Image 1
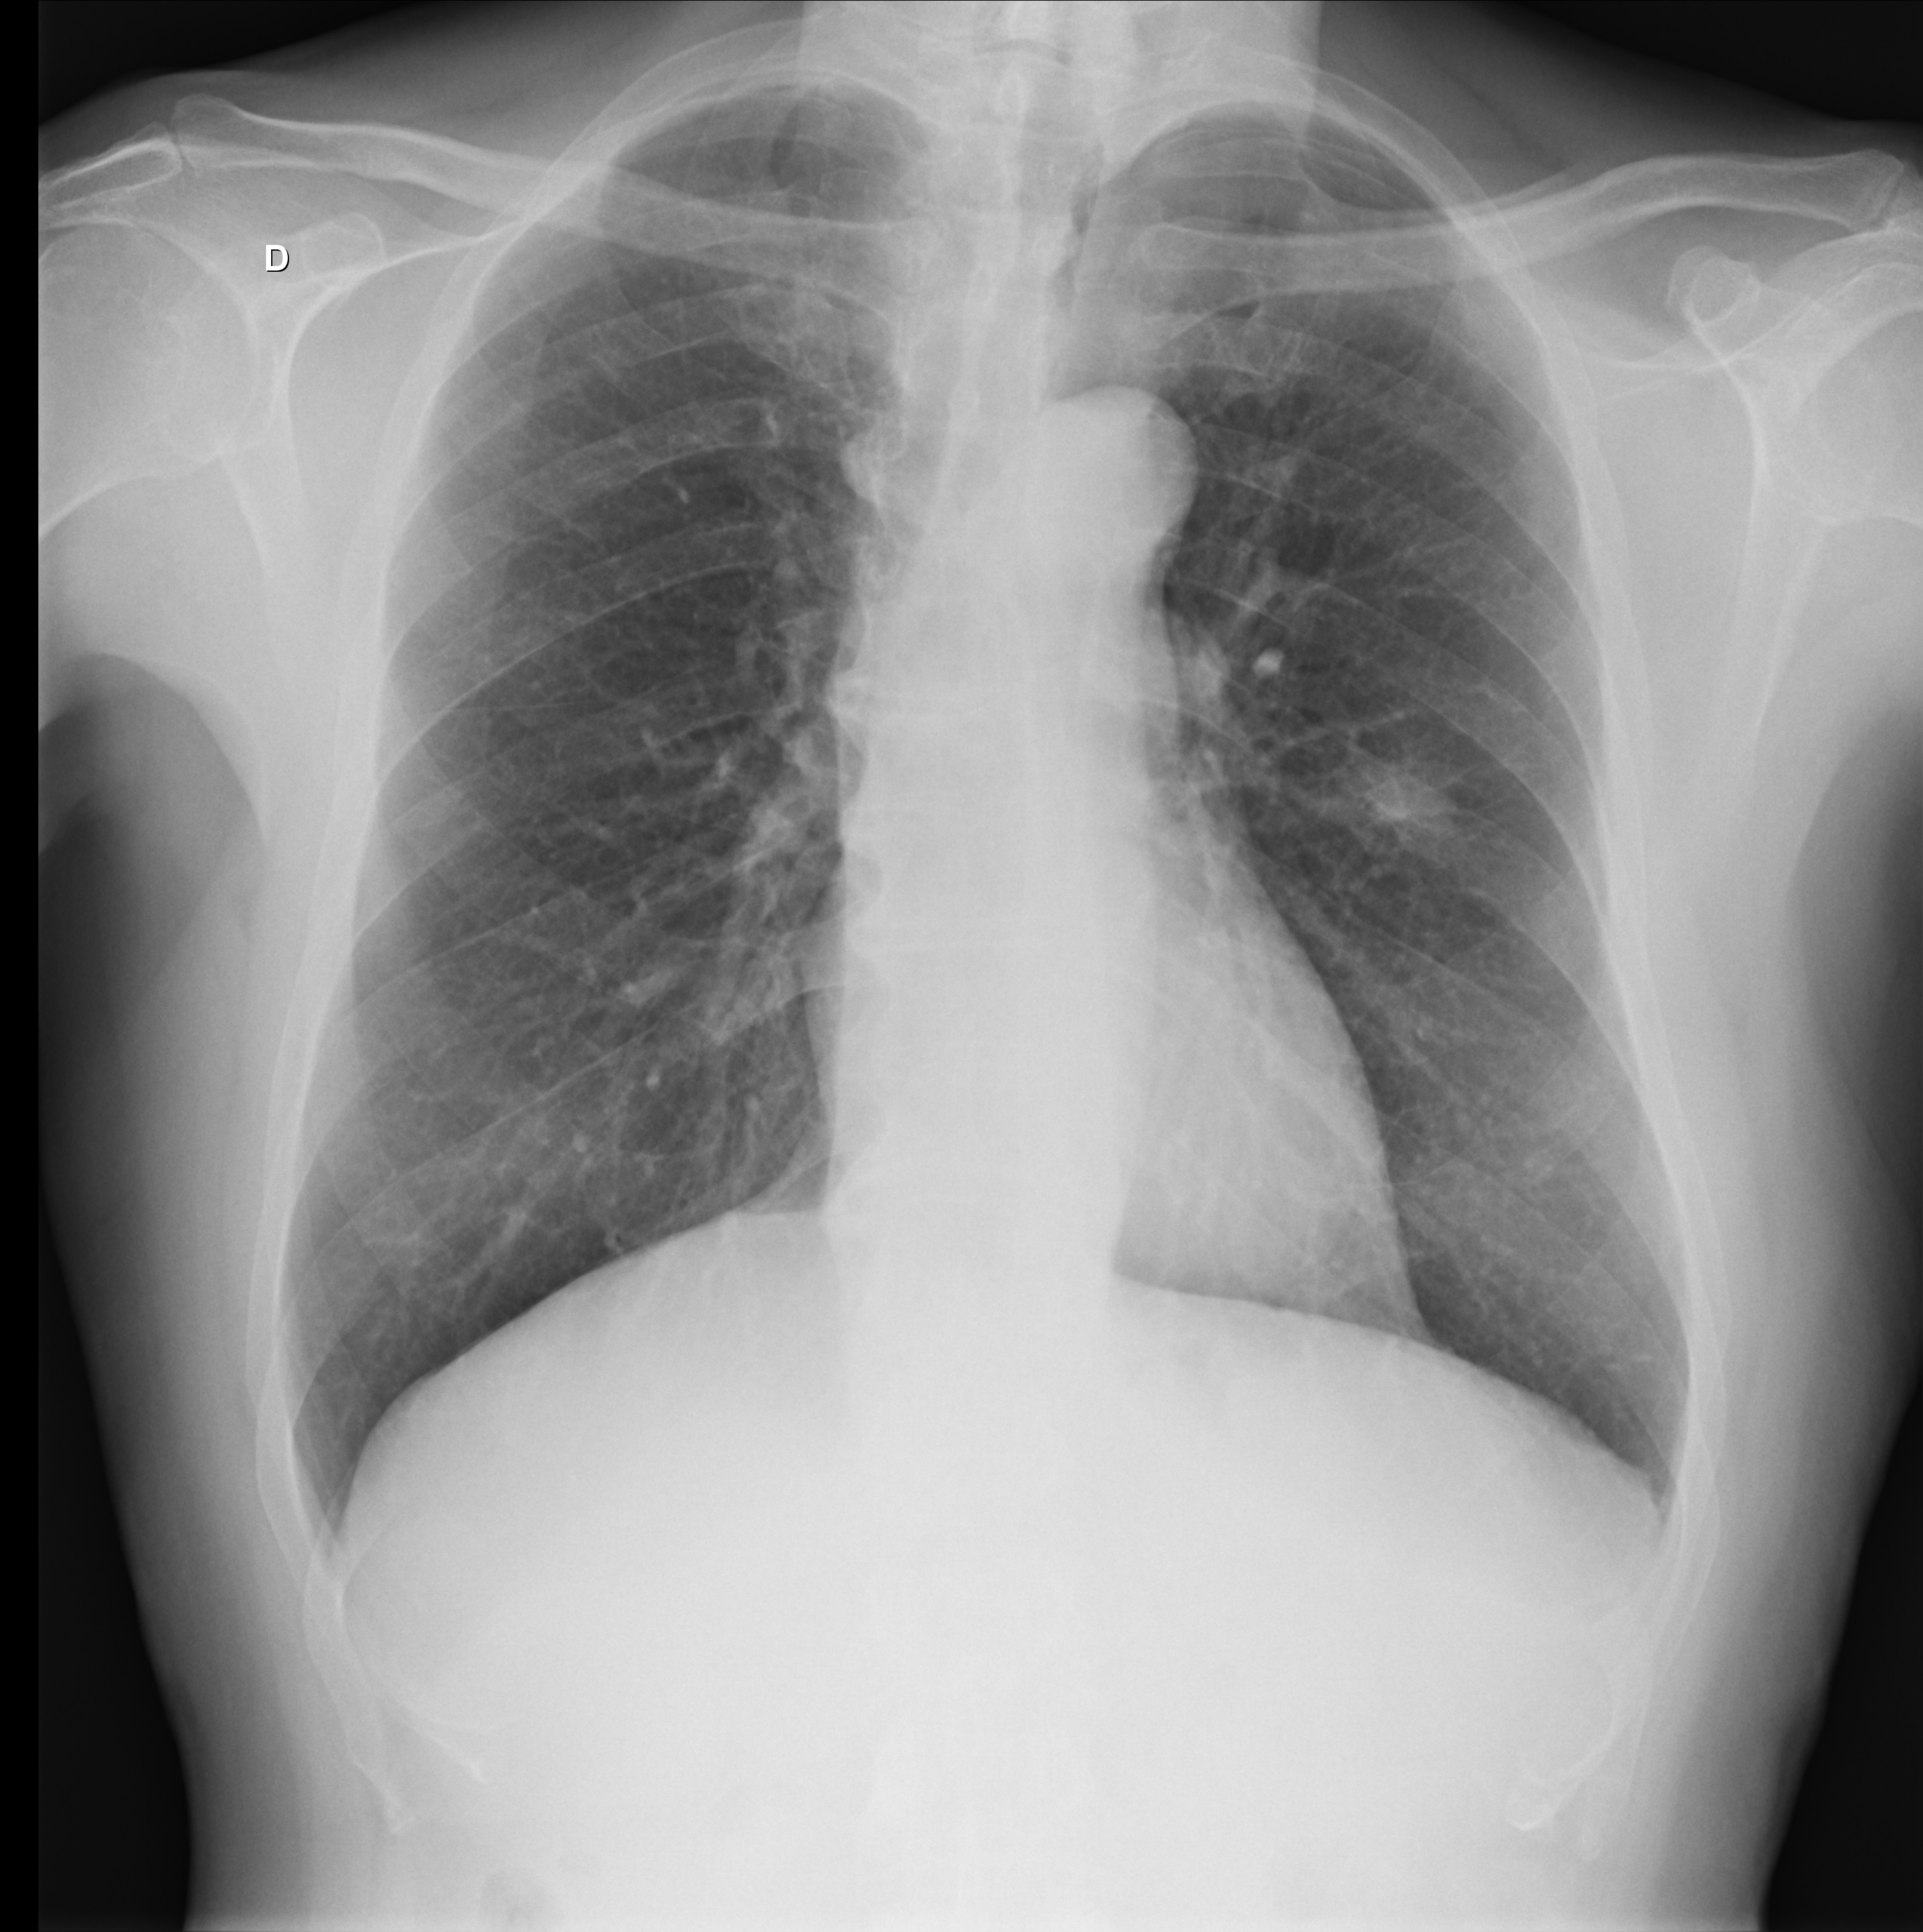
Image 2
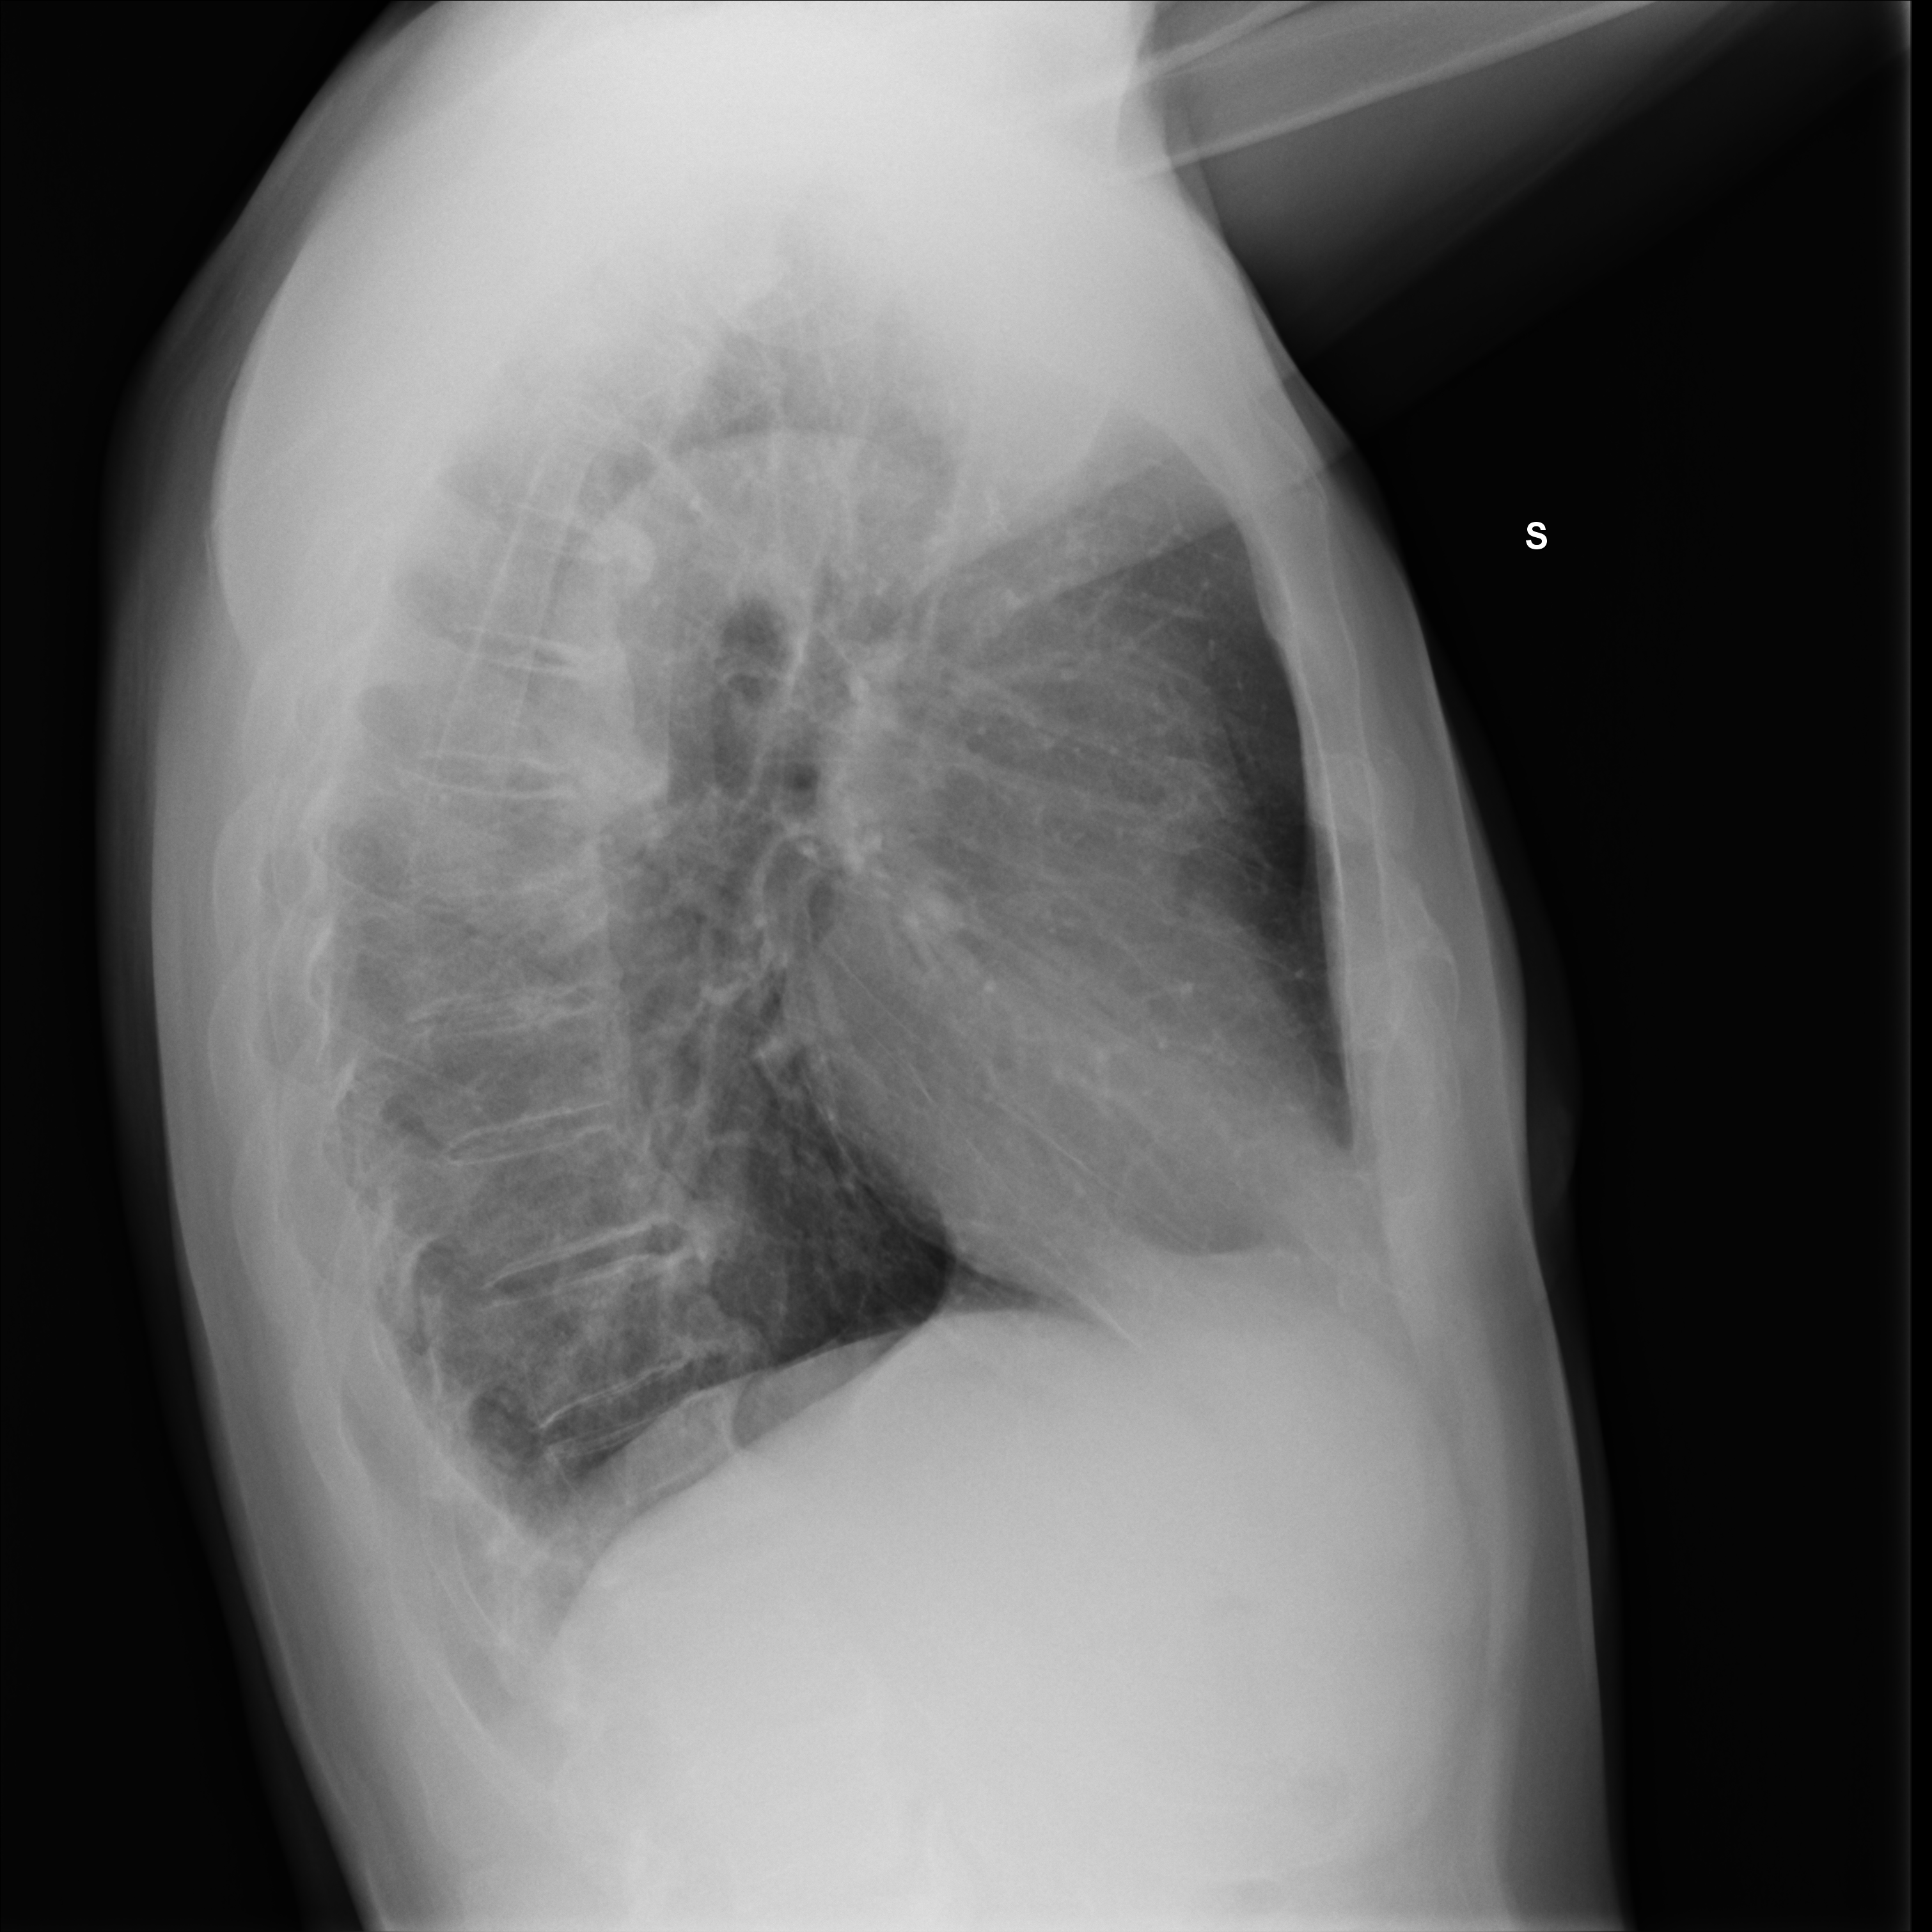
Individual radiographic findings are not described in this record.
Examination: chest radiography. Views: PA (Image 1), lateral (Image 2).
COVID-19 swab result:
Negative.
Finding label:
Abnormal (finding recorded).